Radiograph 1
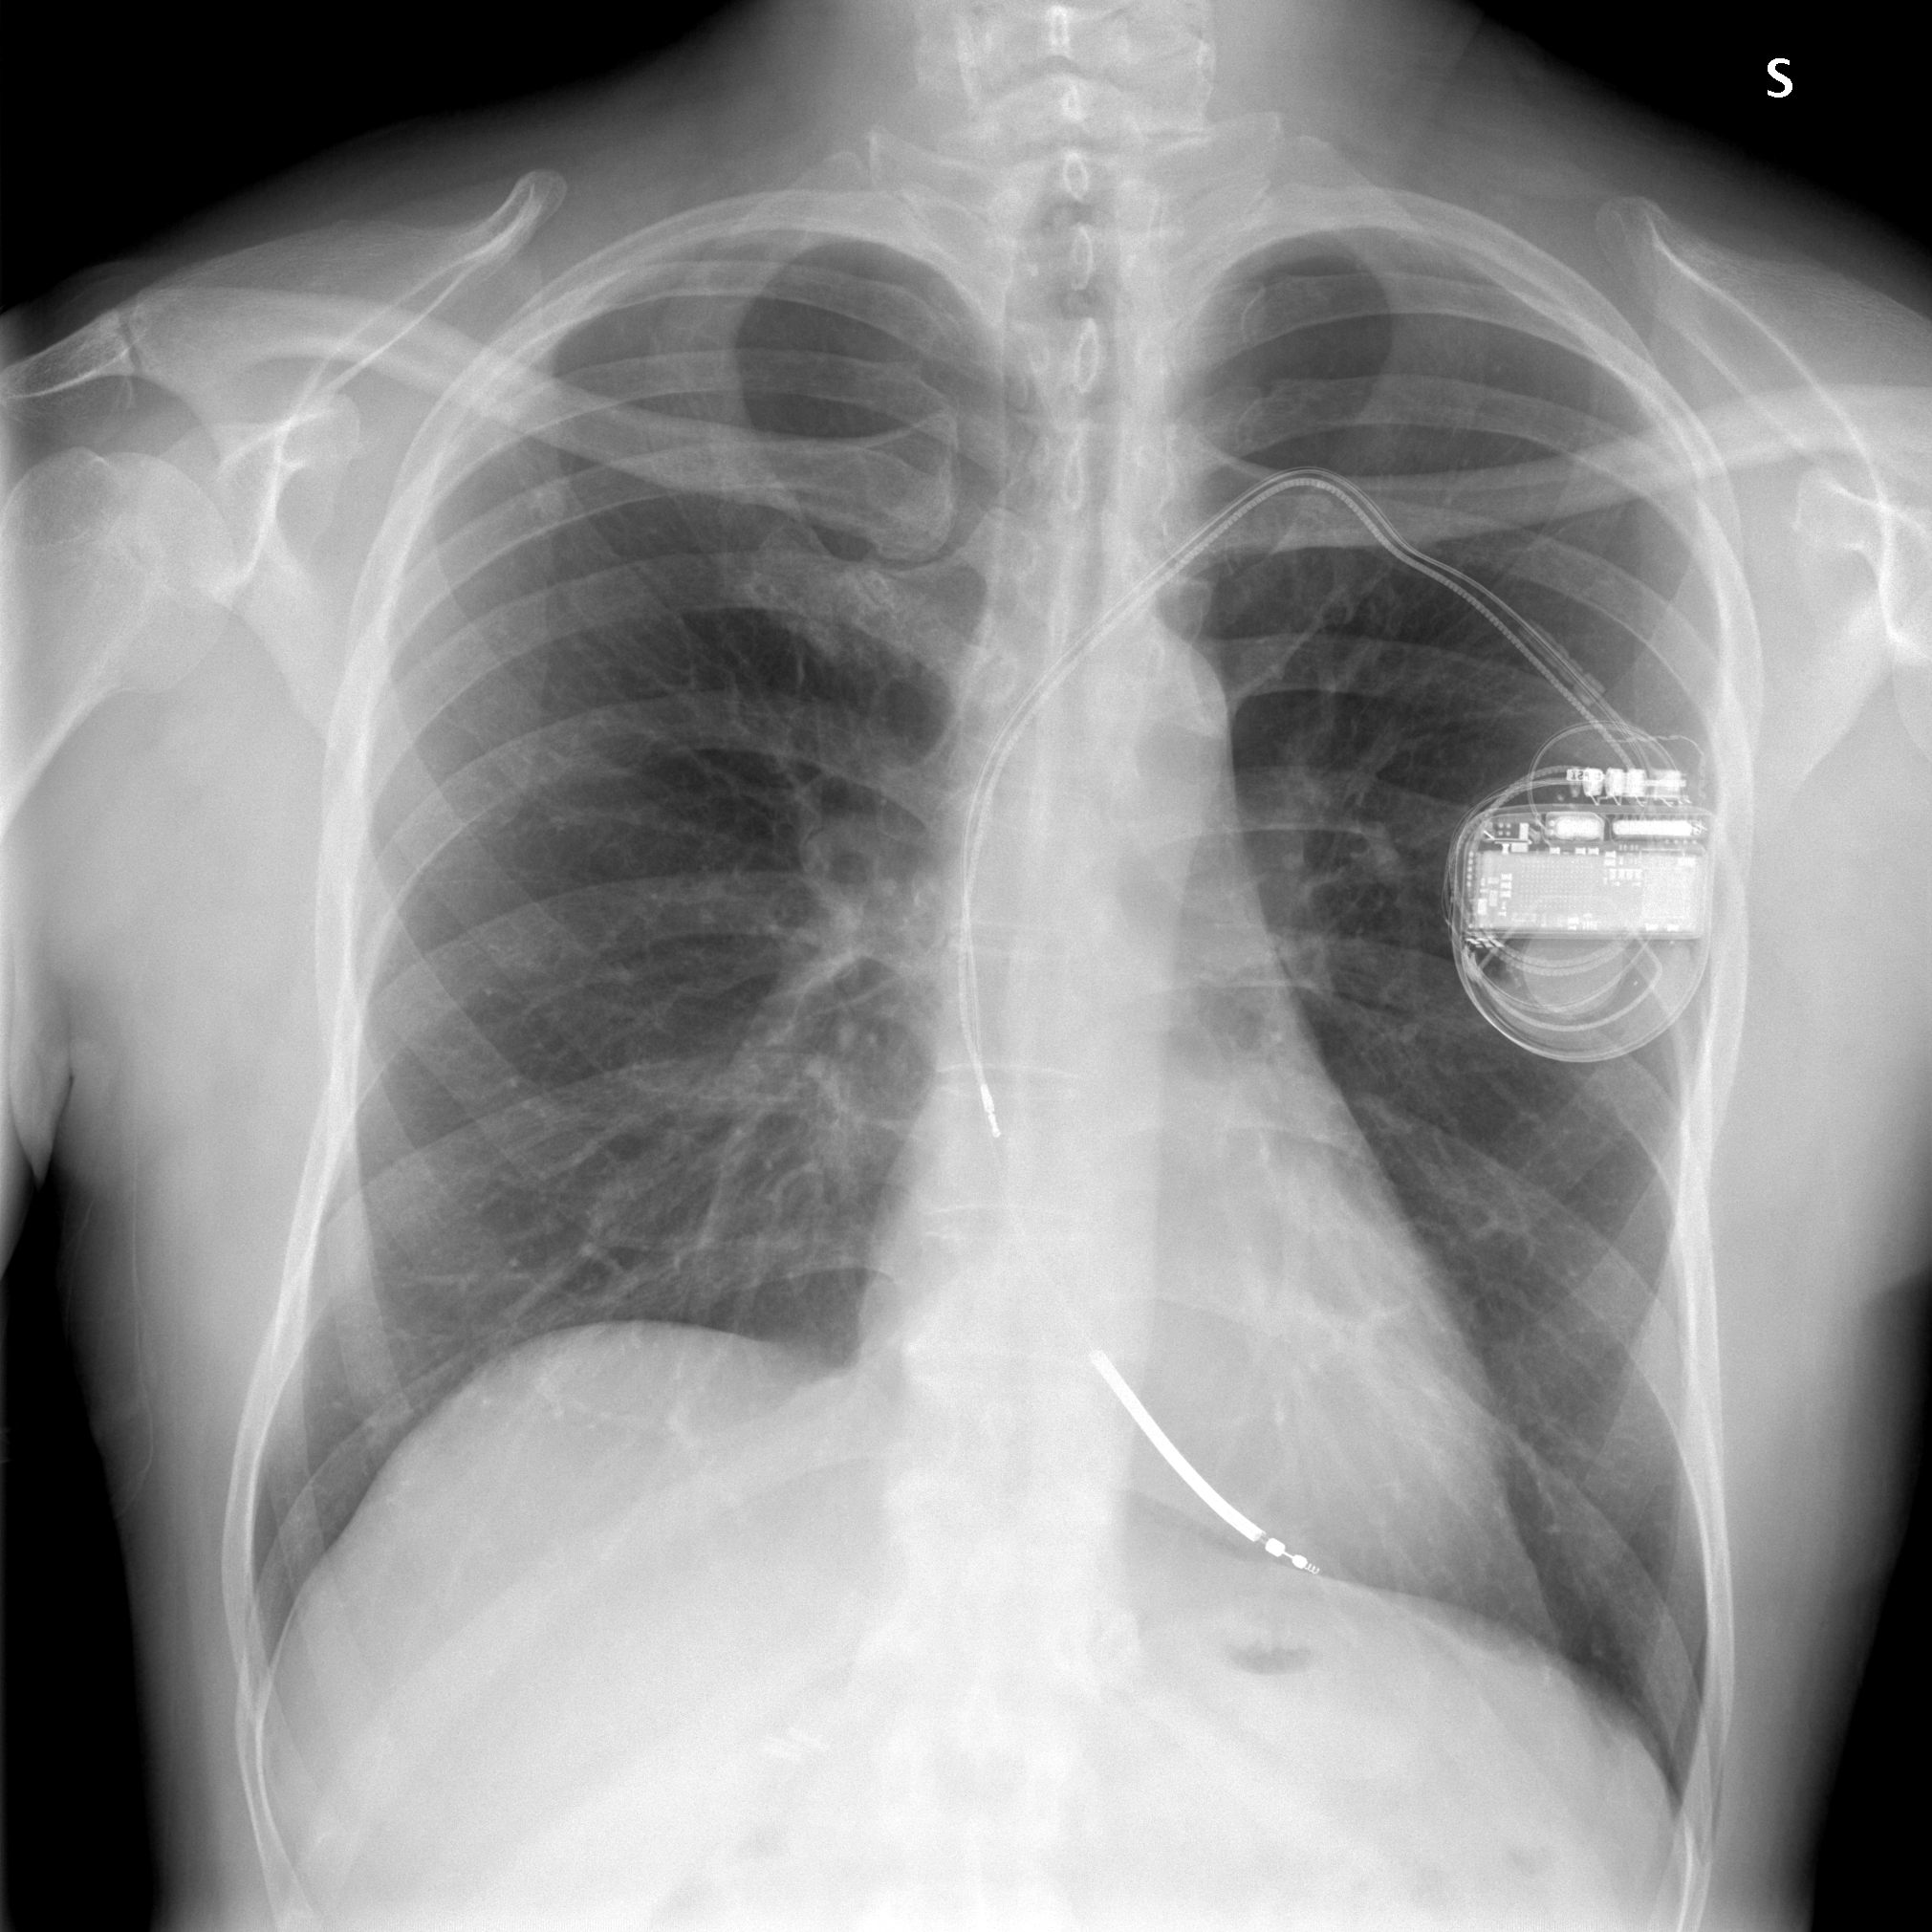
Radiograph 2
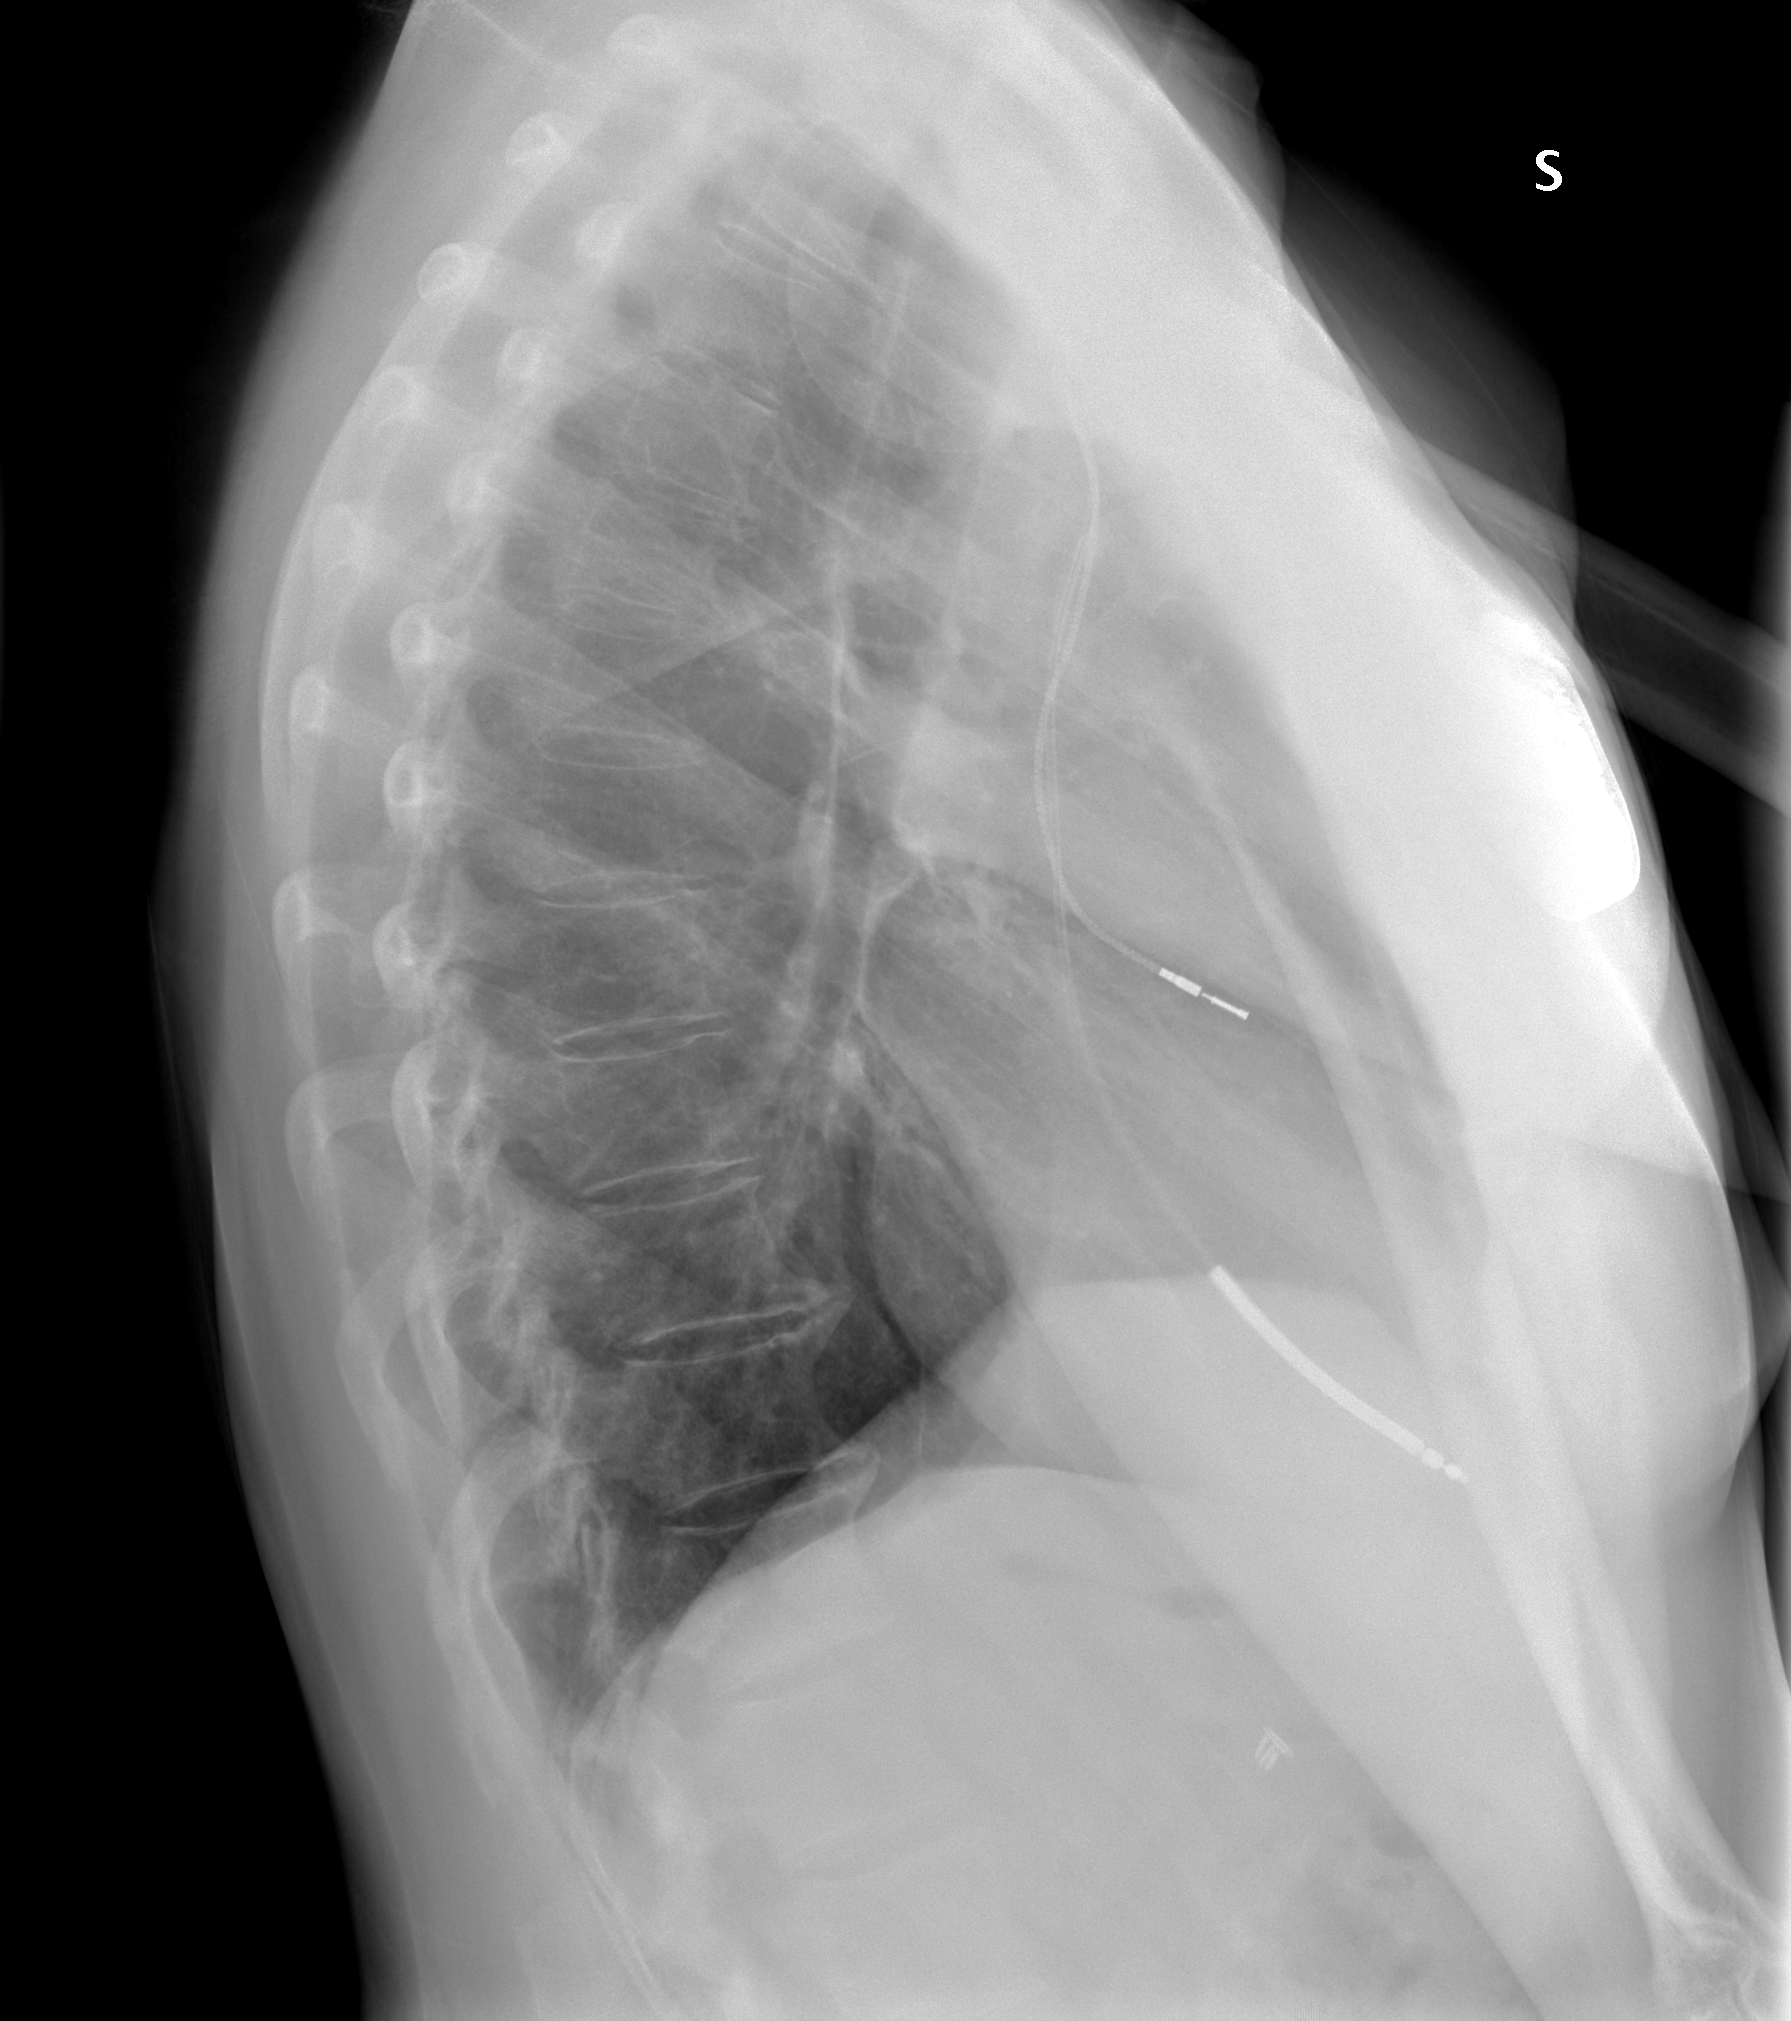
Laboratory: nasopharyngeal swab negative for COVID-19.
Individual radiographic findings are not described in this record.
Chest radiographs from one examination: PA (Radiograph 1), lateral (Radiograph 2).
At least one radiological finding was recorded.